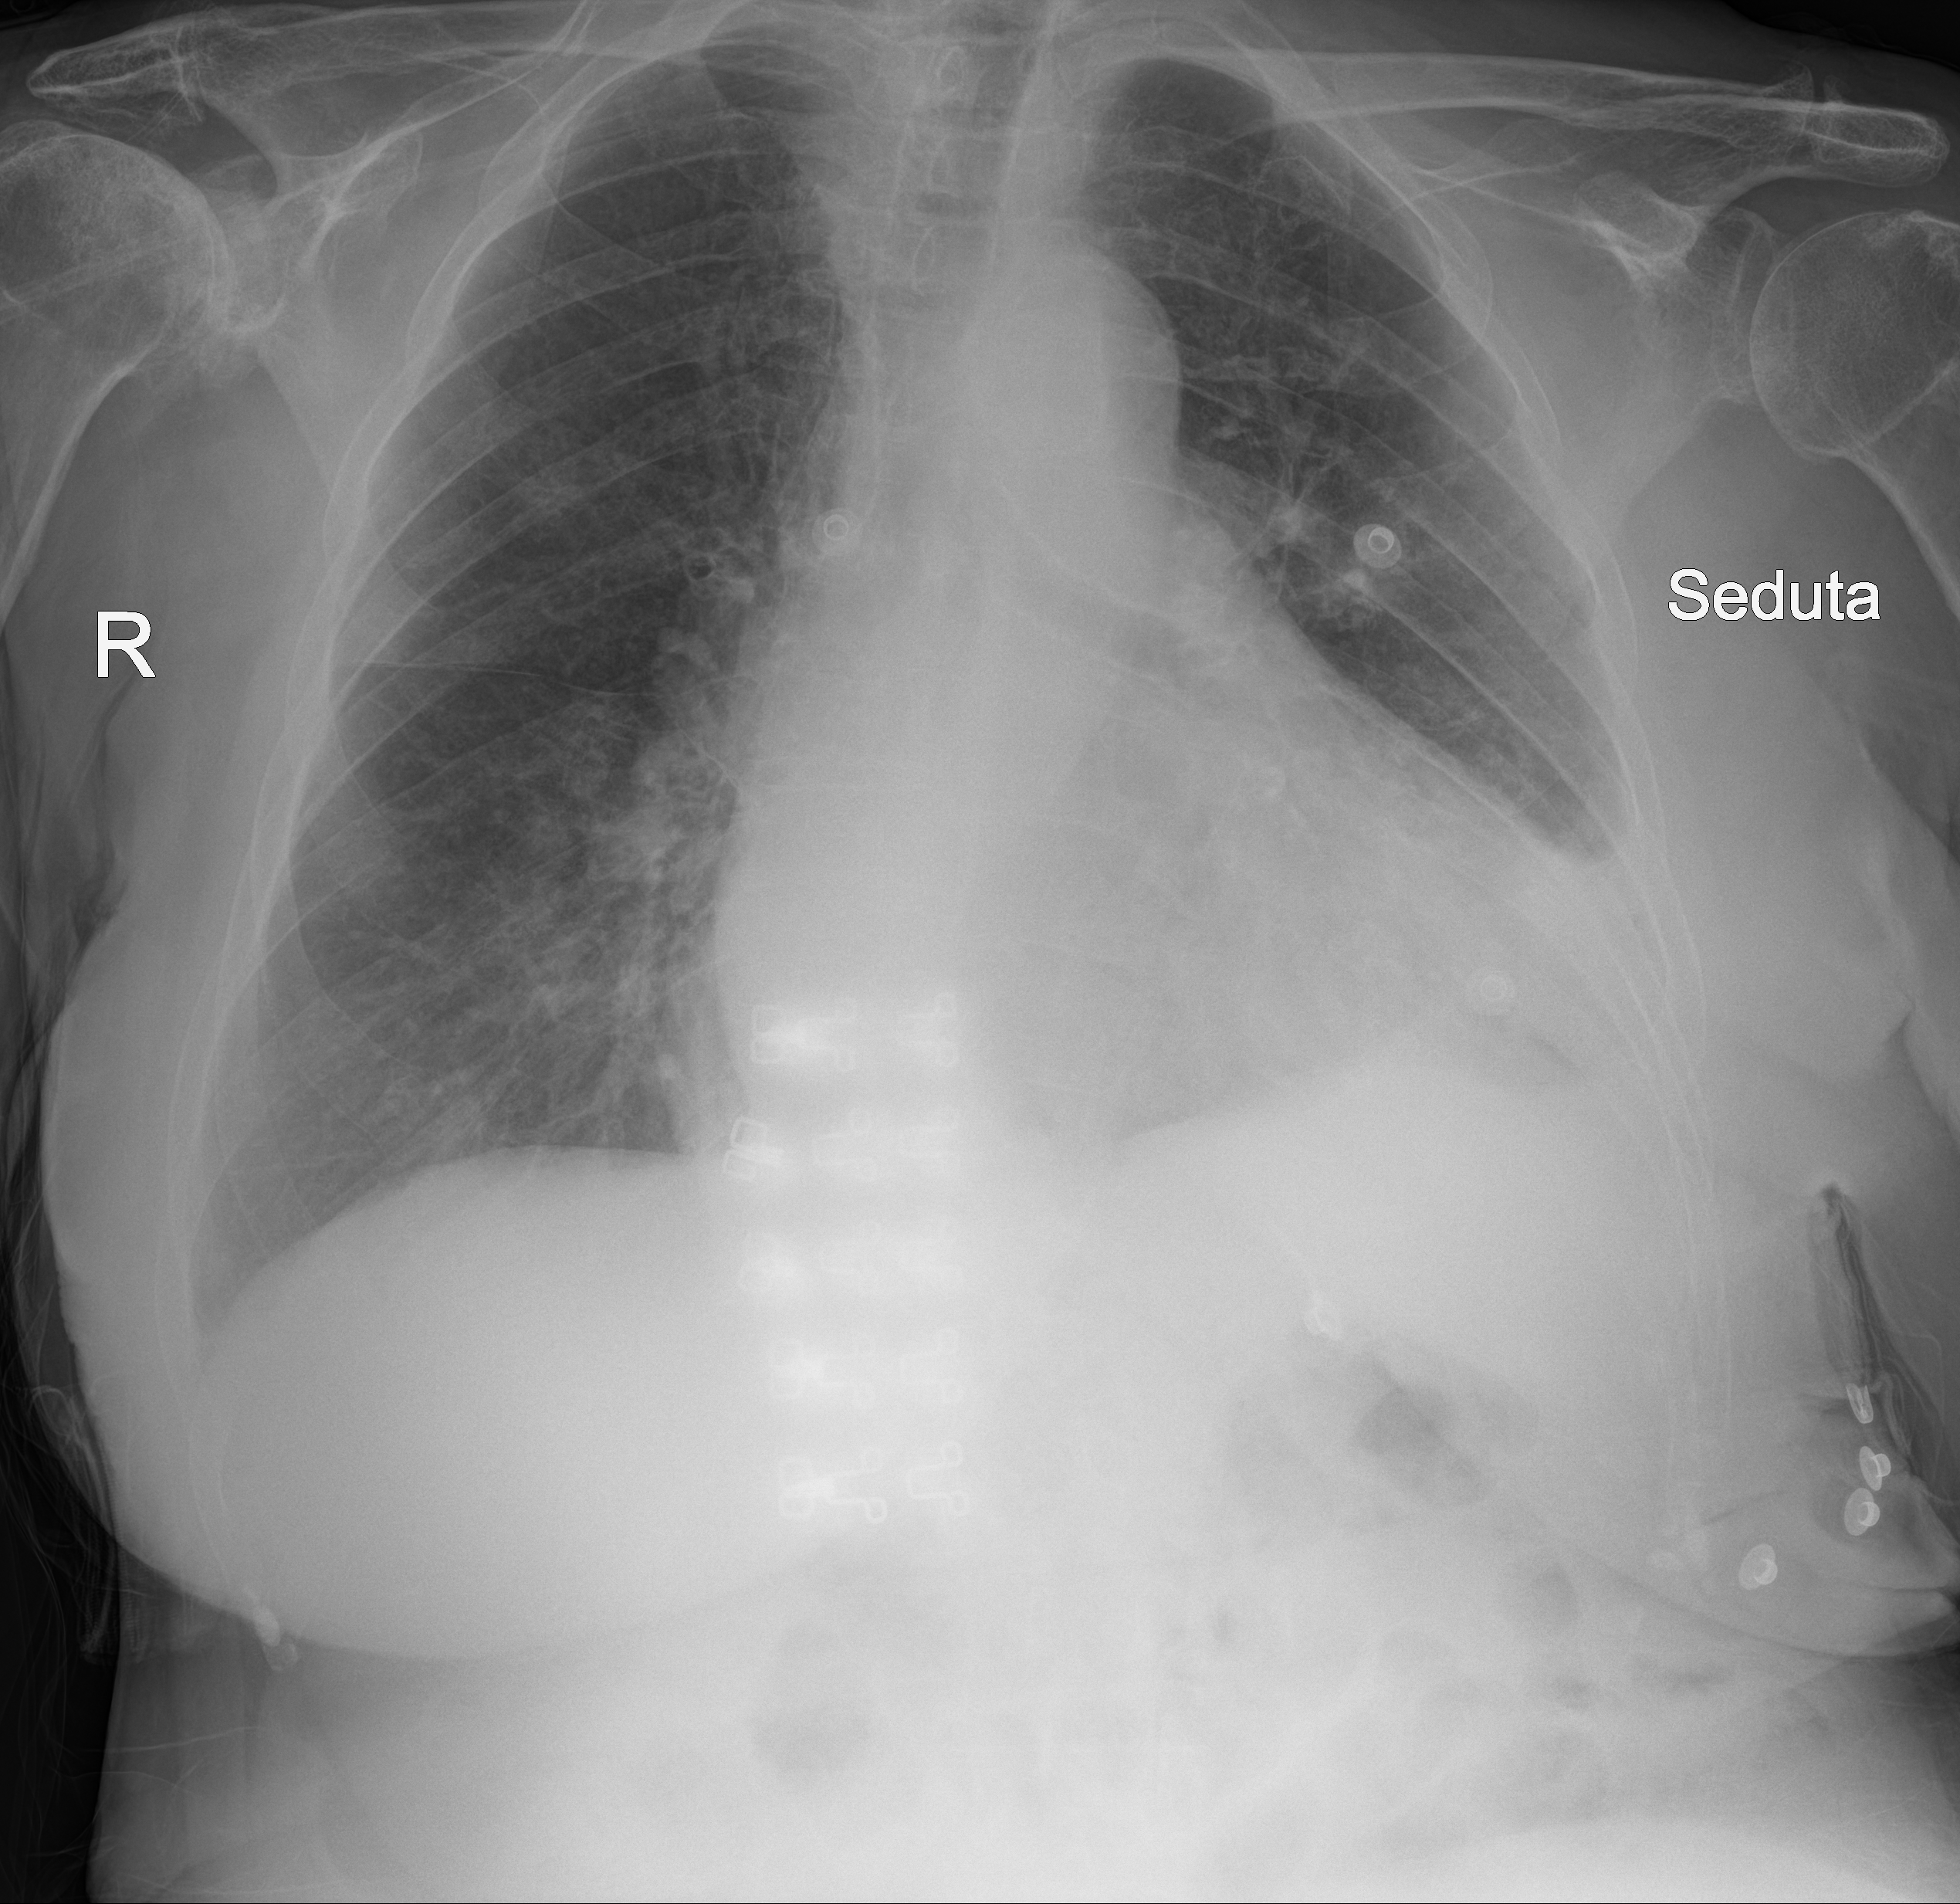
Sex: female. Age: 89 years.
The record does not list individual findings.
Chest X-ray, anteroposterior (AP) projection.
The patient's COVID-19 swab test came back positive.